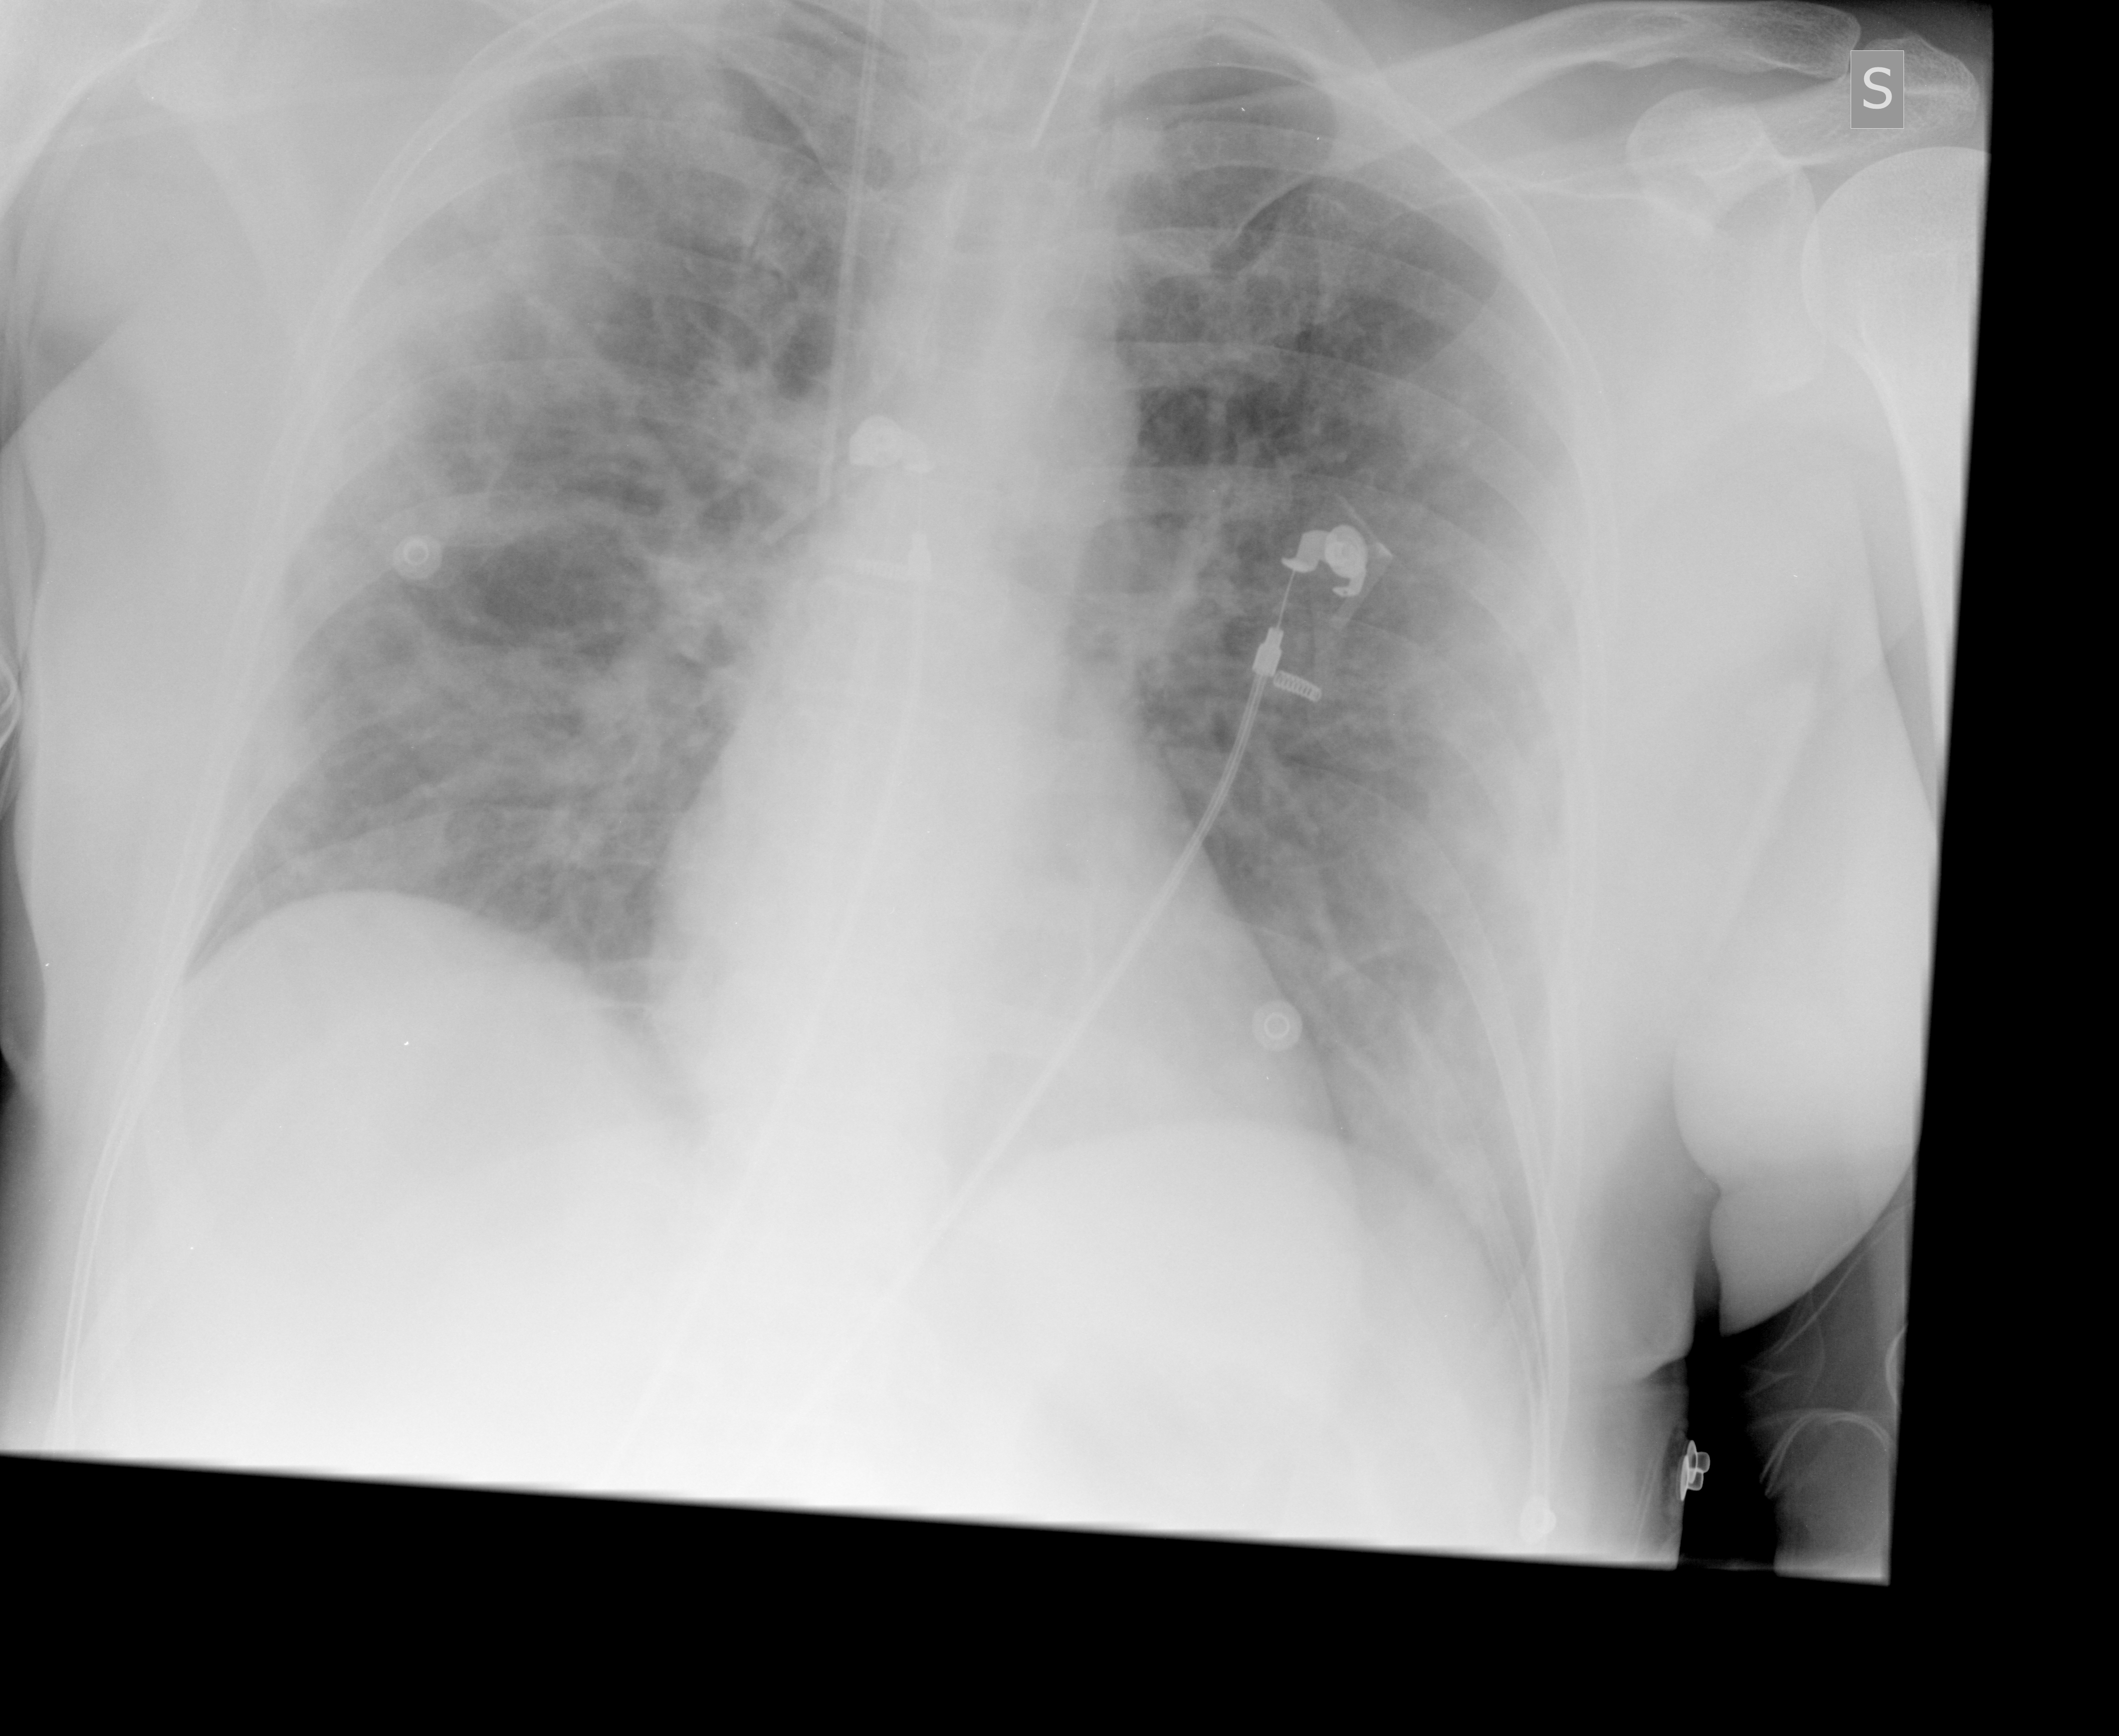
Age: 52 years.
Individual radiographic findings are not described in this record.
Study: chest radiograph
View: AP (anteroposterior)
Patient sex: female
SARS-CoV-2 swab result: positive